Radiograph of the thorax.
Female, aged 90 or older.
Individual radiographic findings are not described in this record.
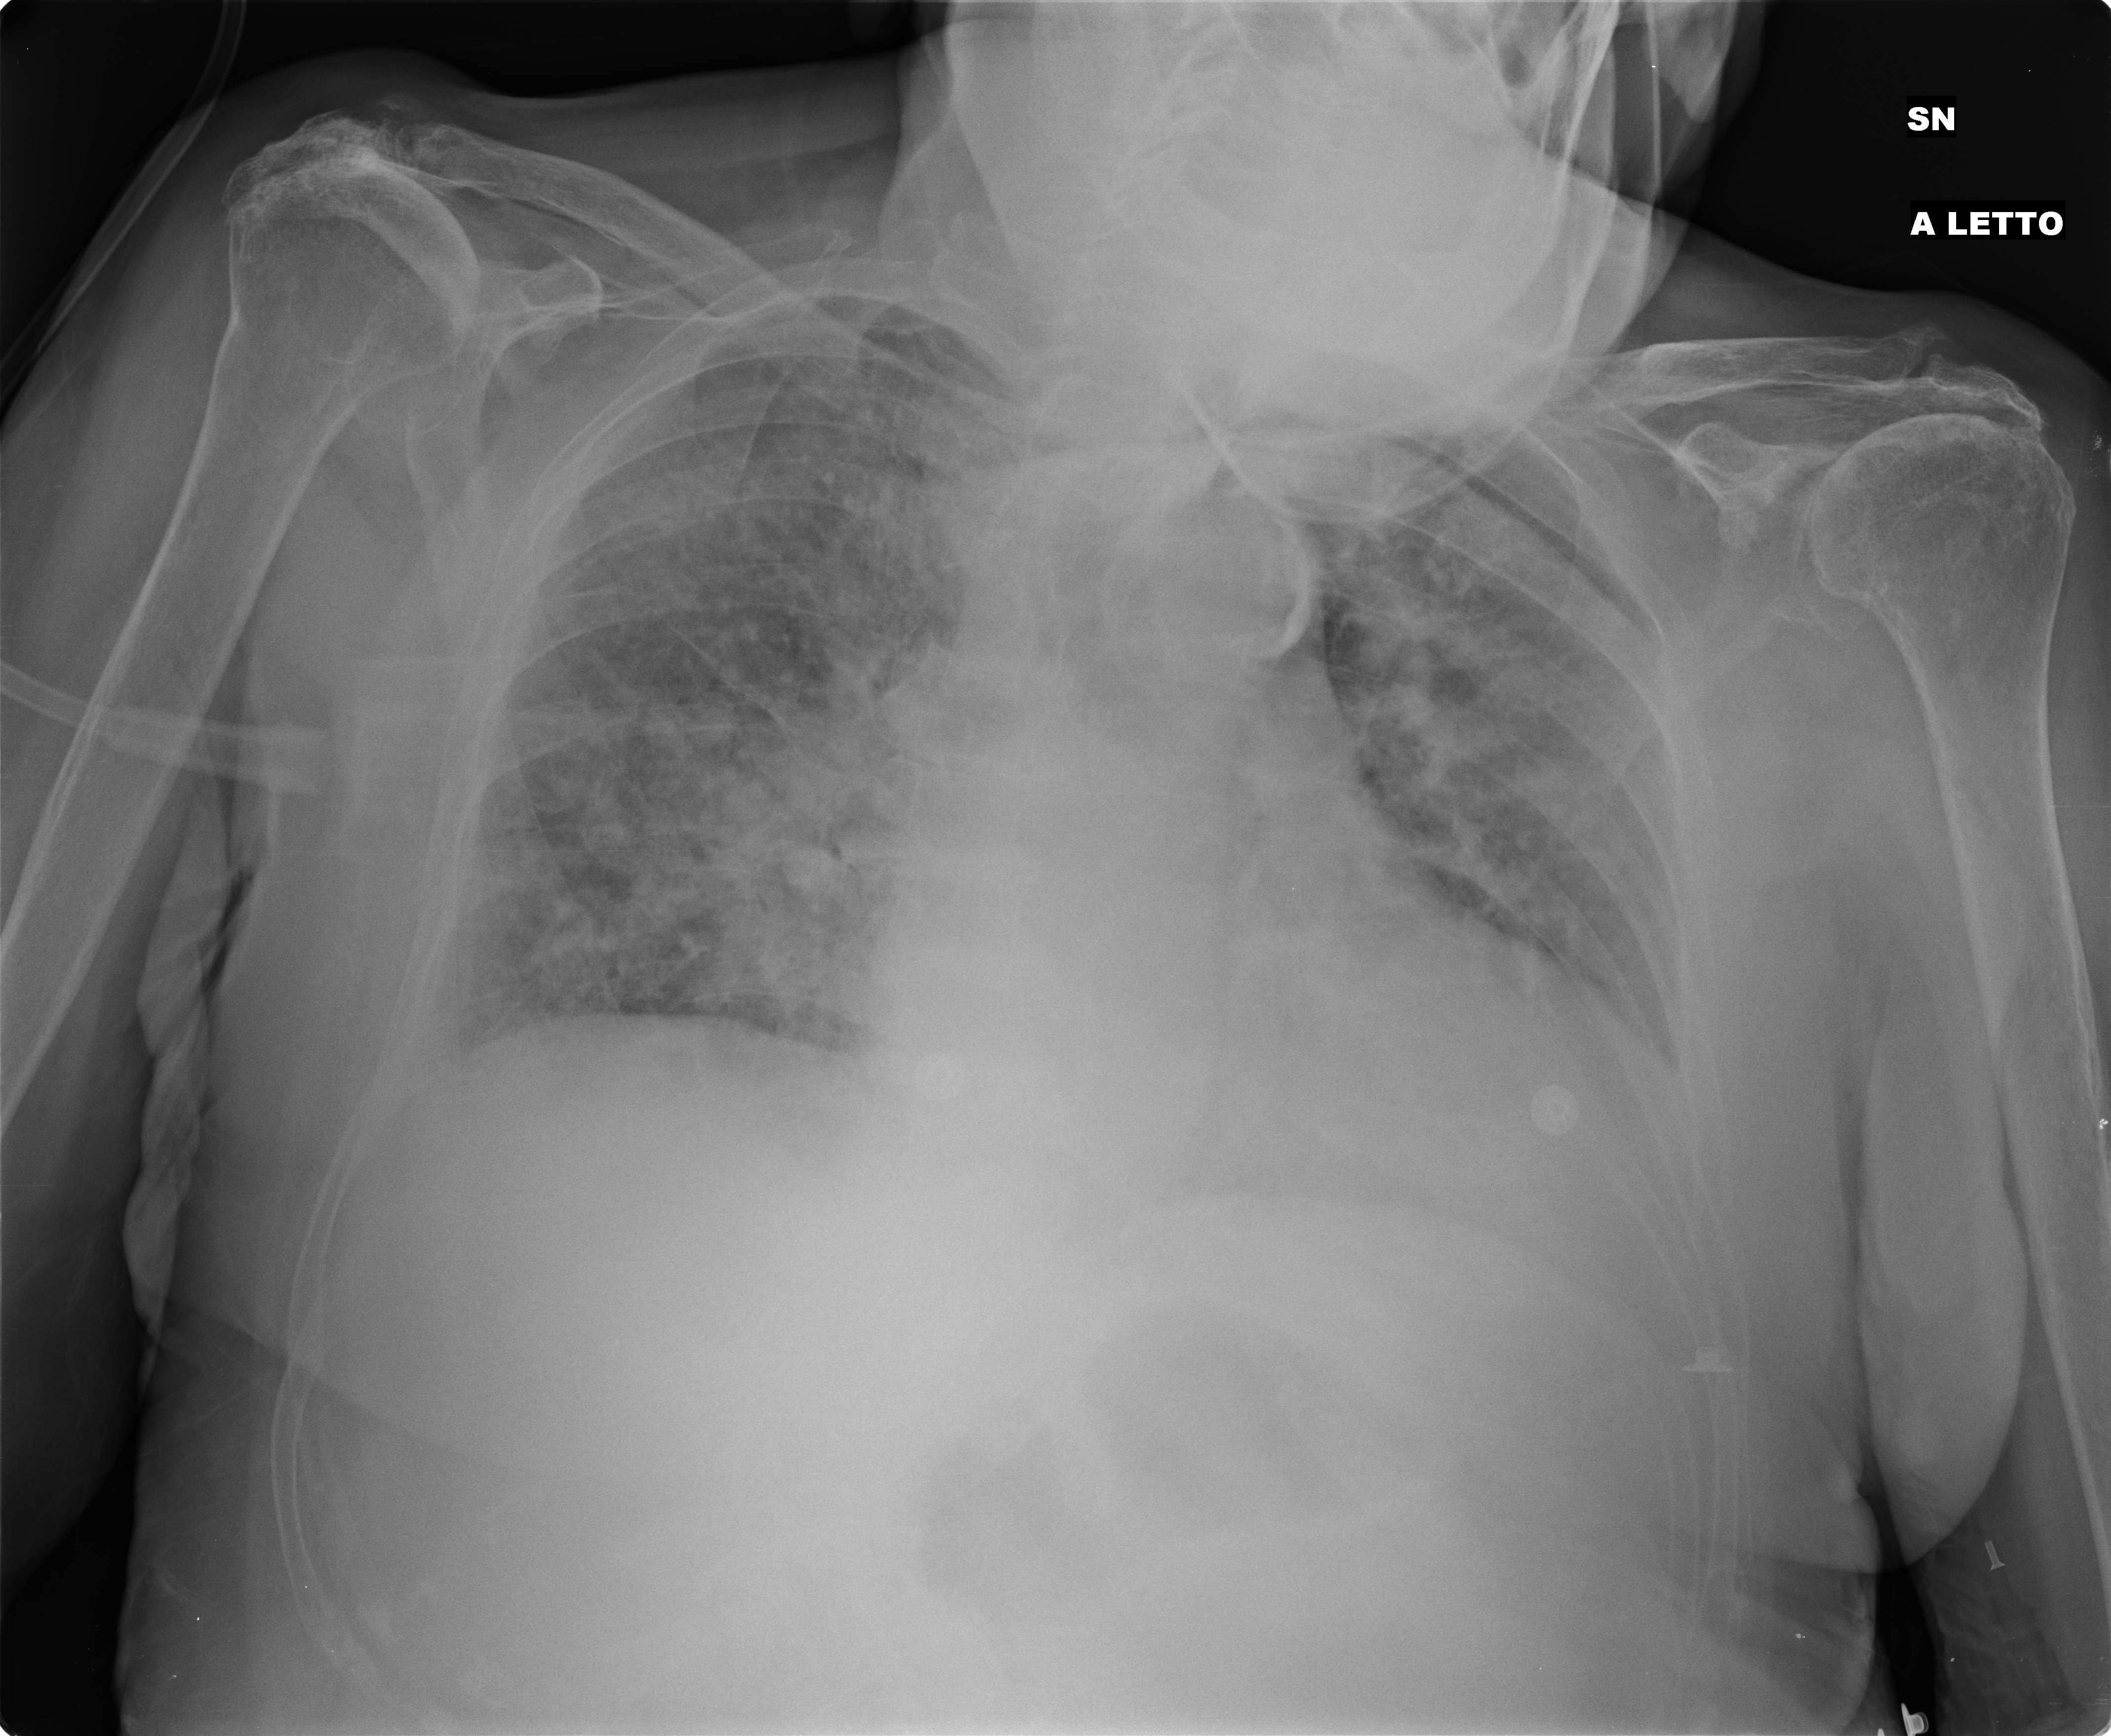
SARS-CoV-2 swab:
Positive (virus detected).
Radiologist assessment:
Abnormal (finding recorded).